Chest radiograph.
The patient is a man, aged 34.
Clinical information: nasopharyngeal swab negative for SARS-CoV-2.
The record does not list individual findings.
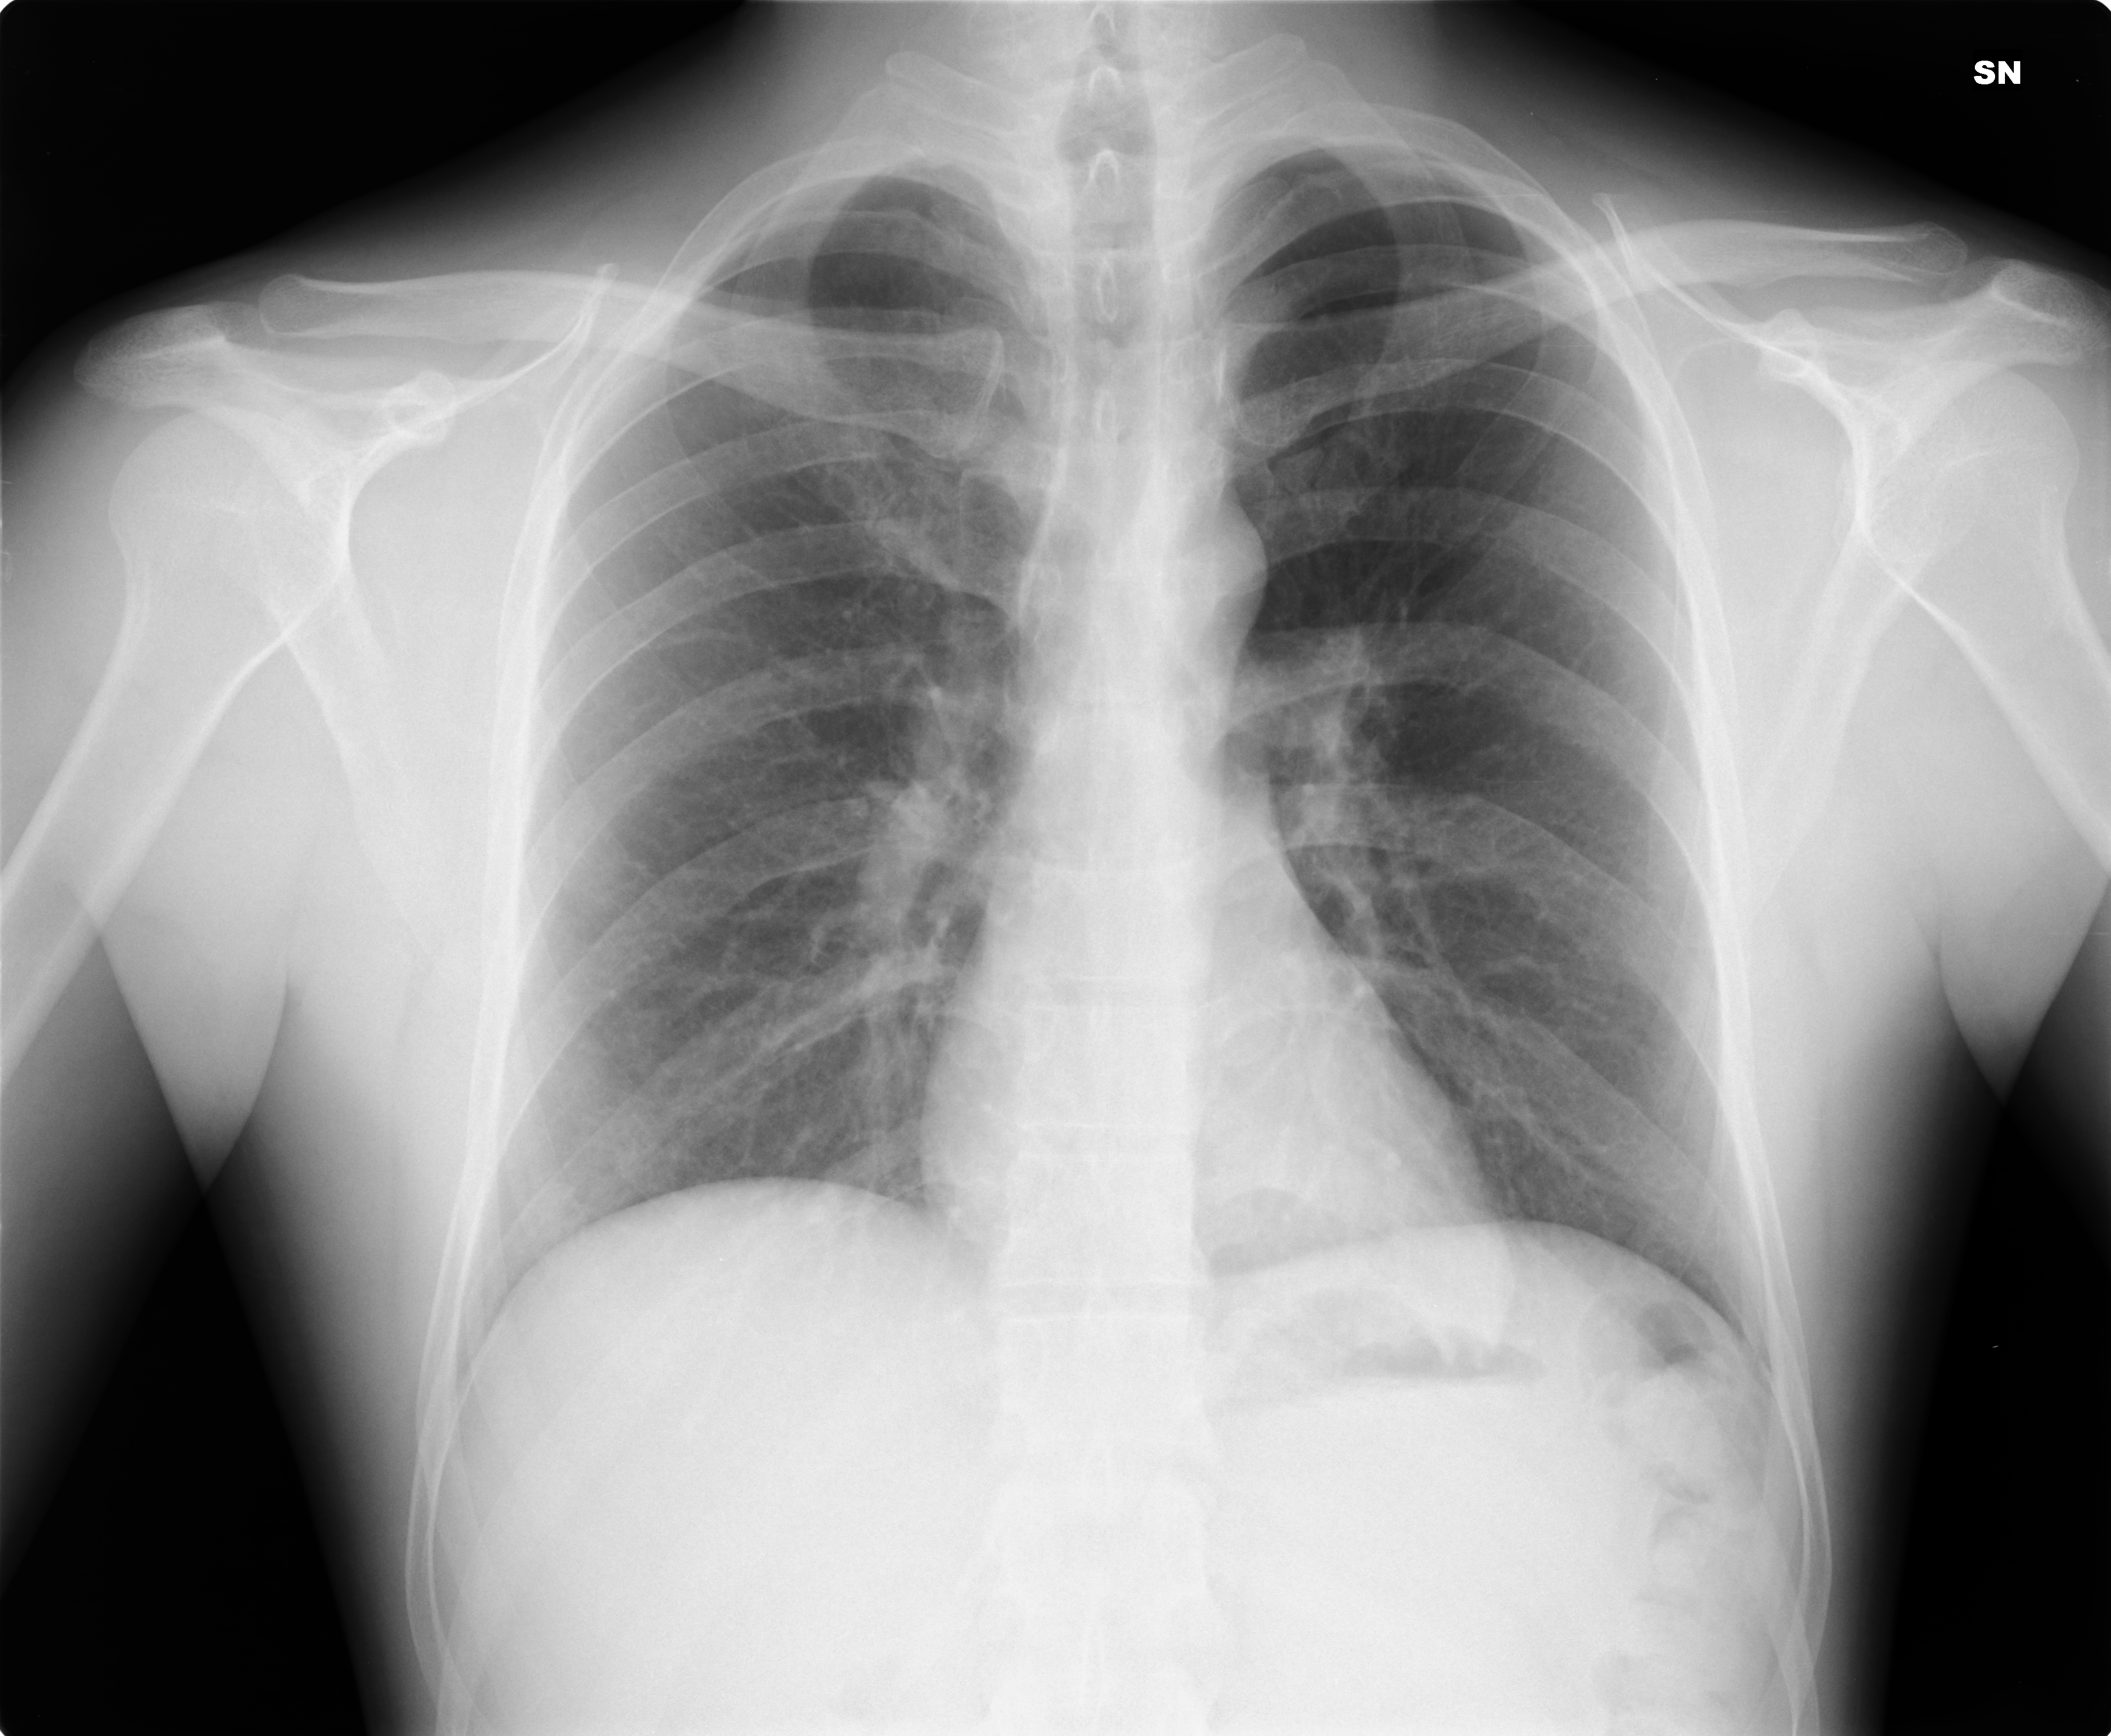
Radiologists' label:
No apparent lung pathology.